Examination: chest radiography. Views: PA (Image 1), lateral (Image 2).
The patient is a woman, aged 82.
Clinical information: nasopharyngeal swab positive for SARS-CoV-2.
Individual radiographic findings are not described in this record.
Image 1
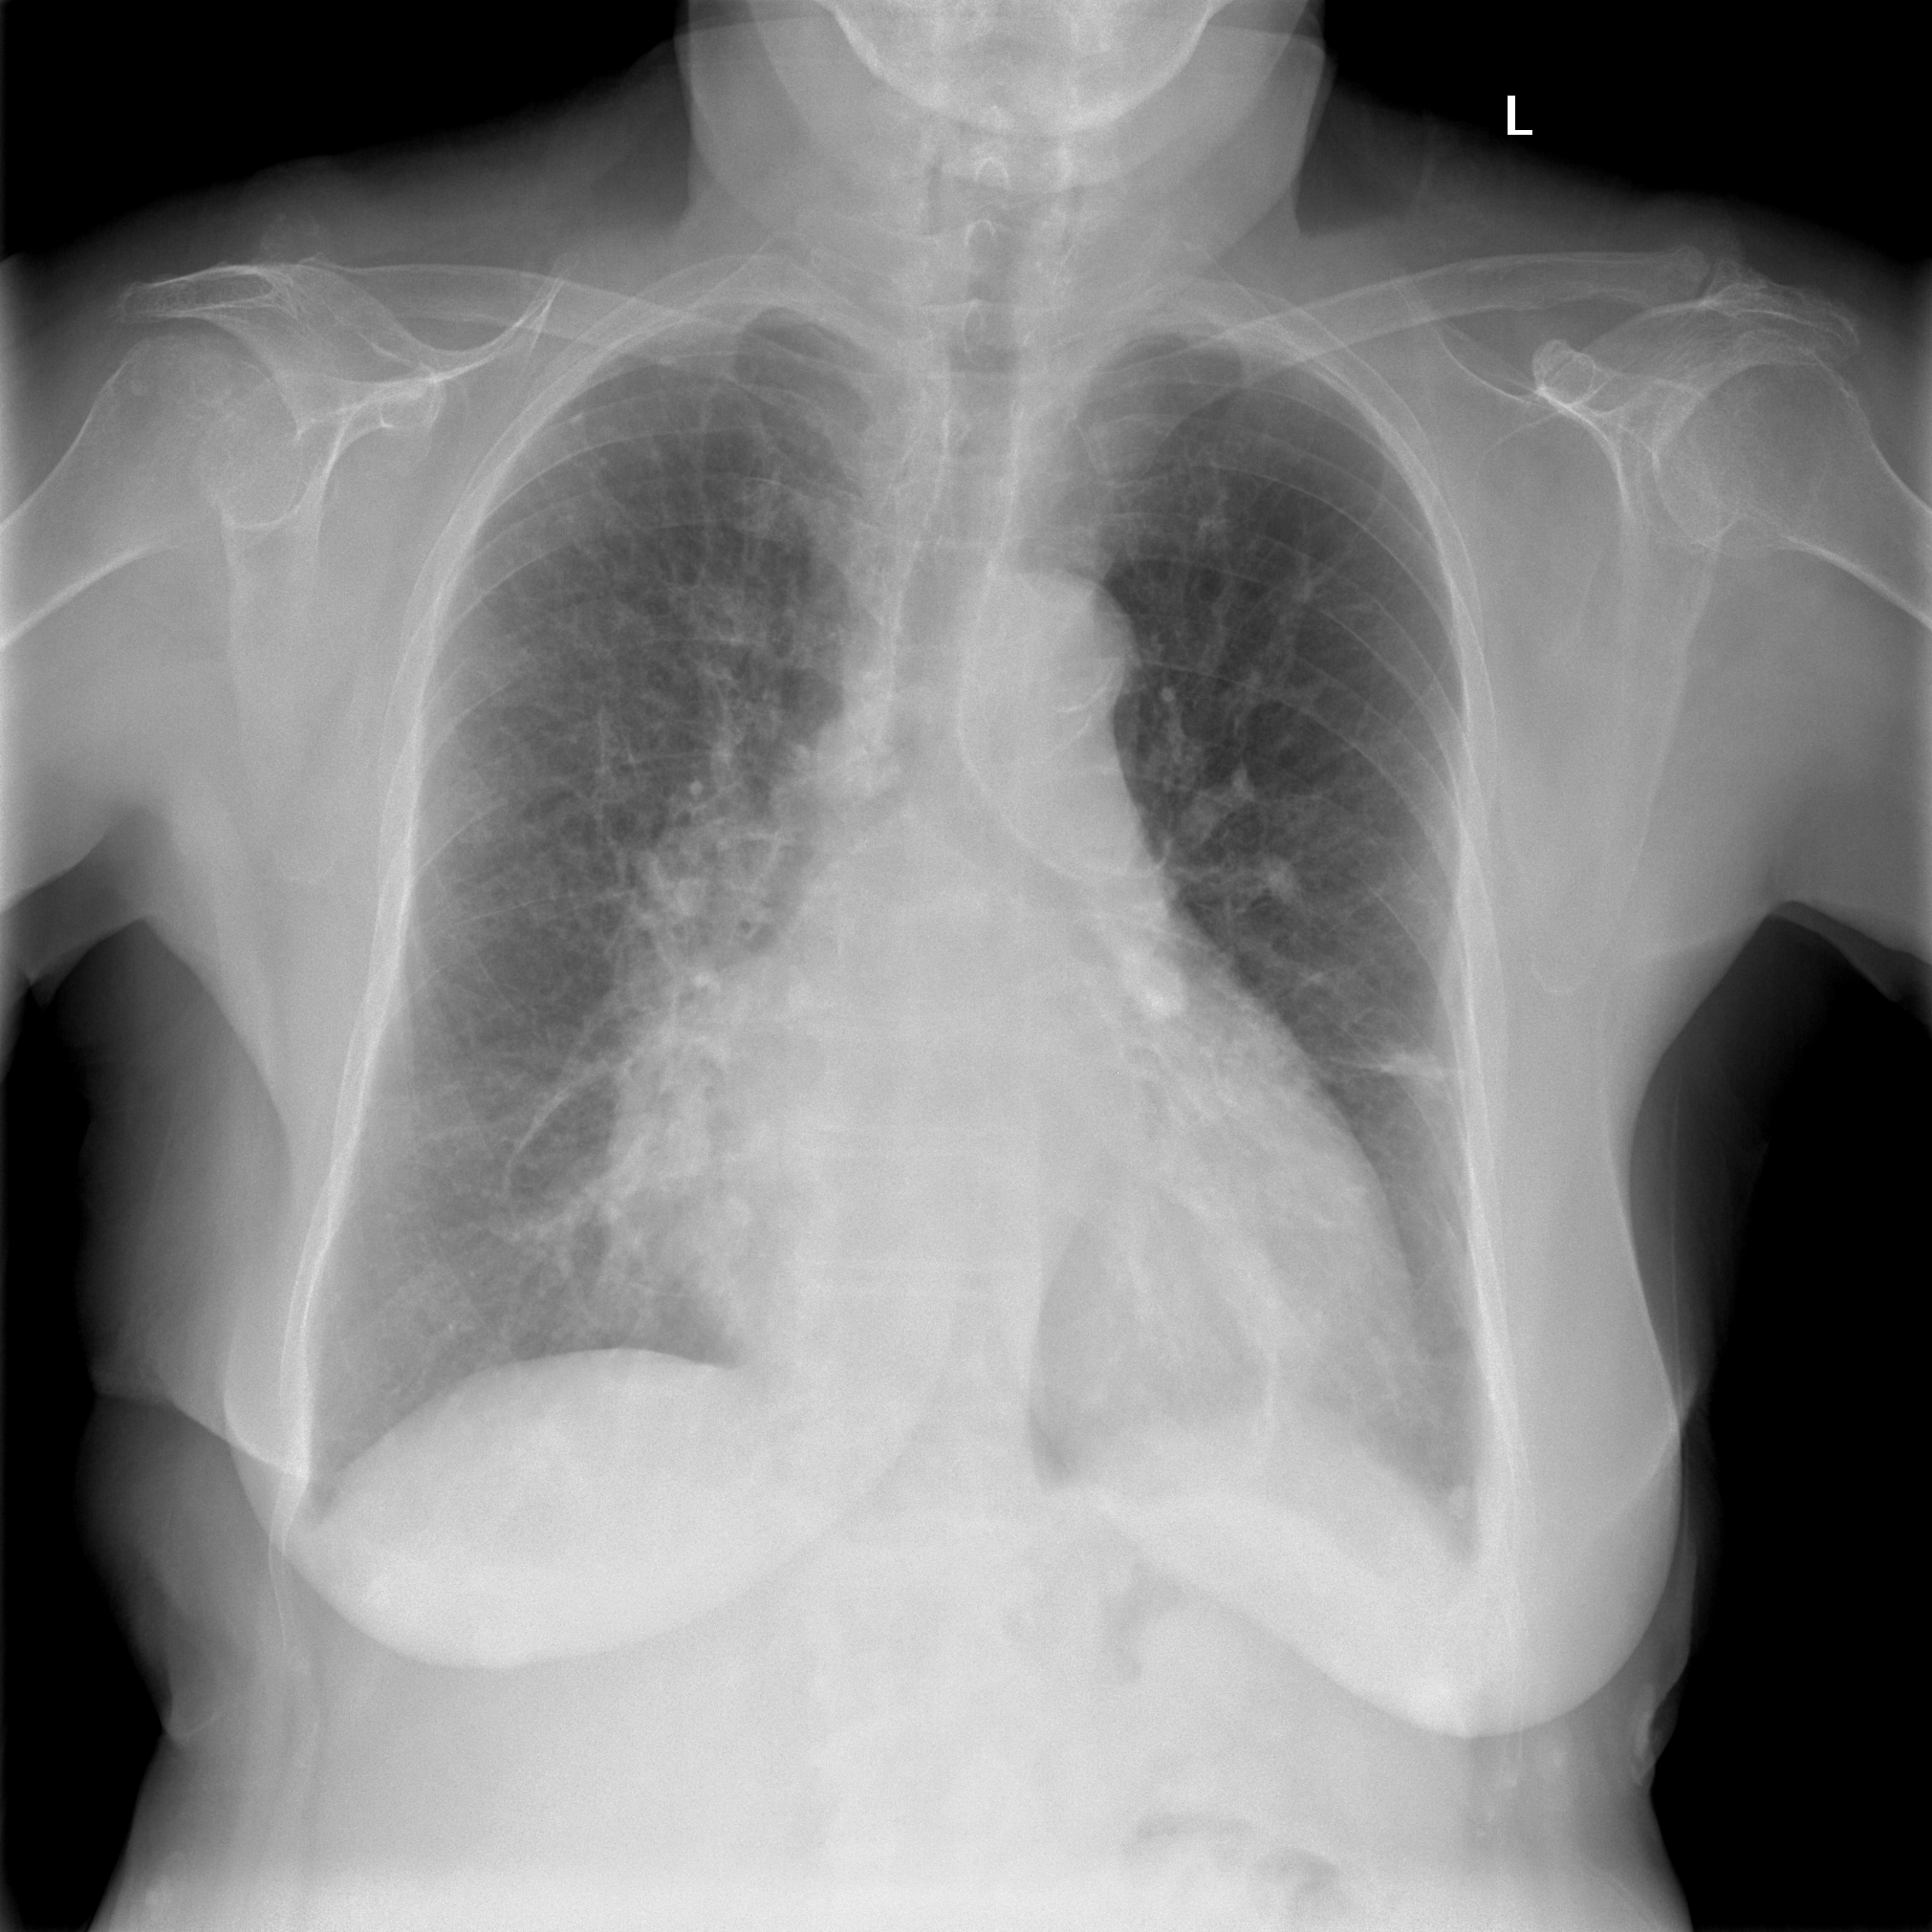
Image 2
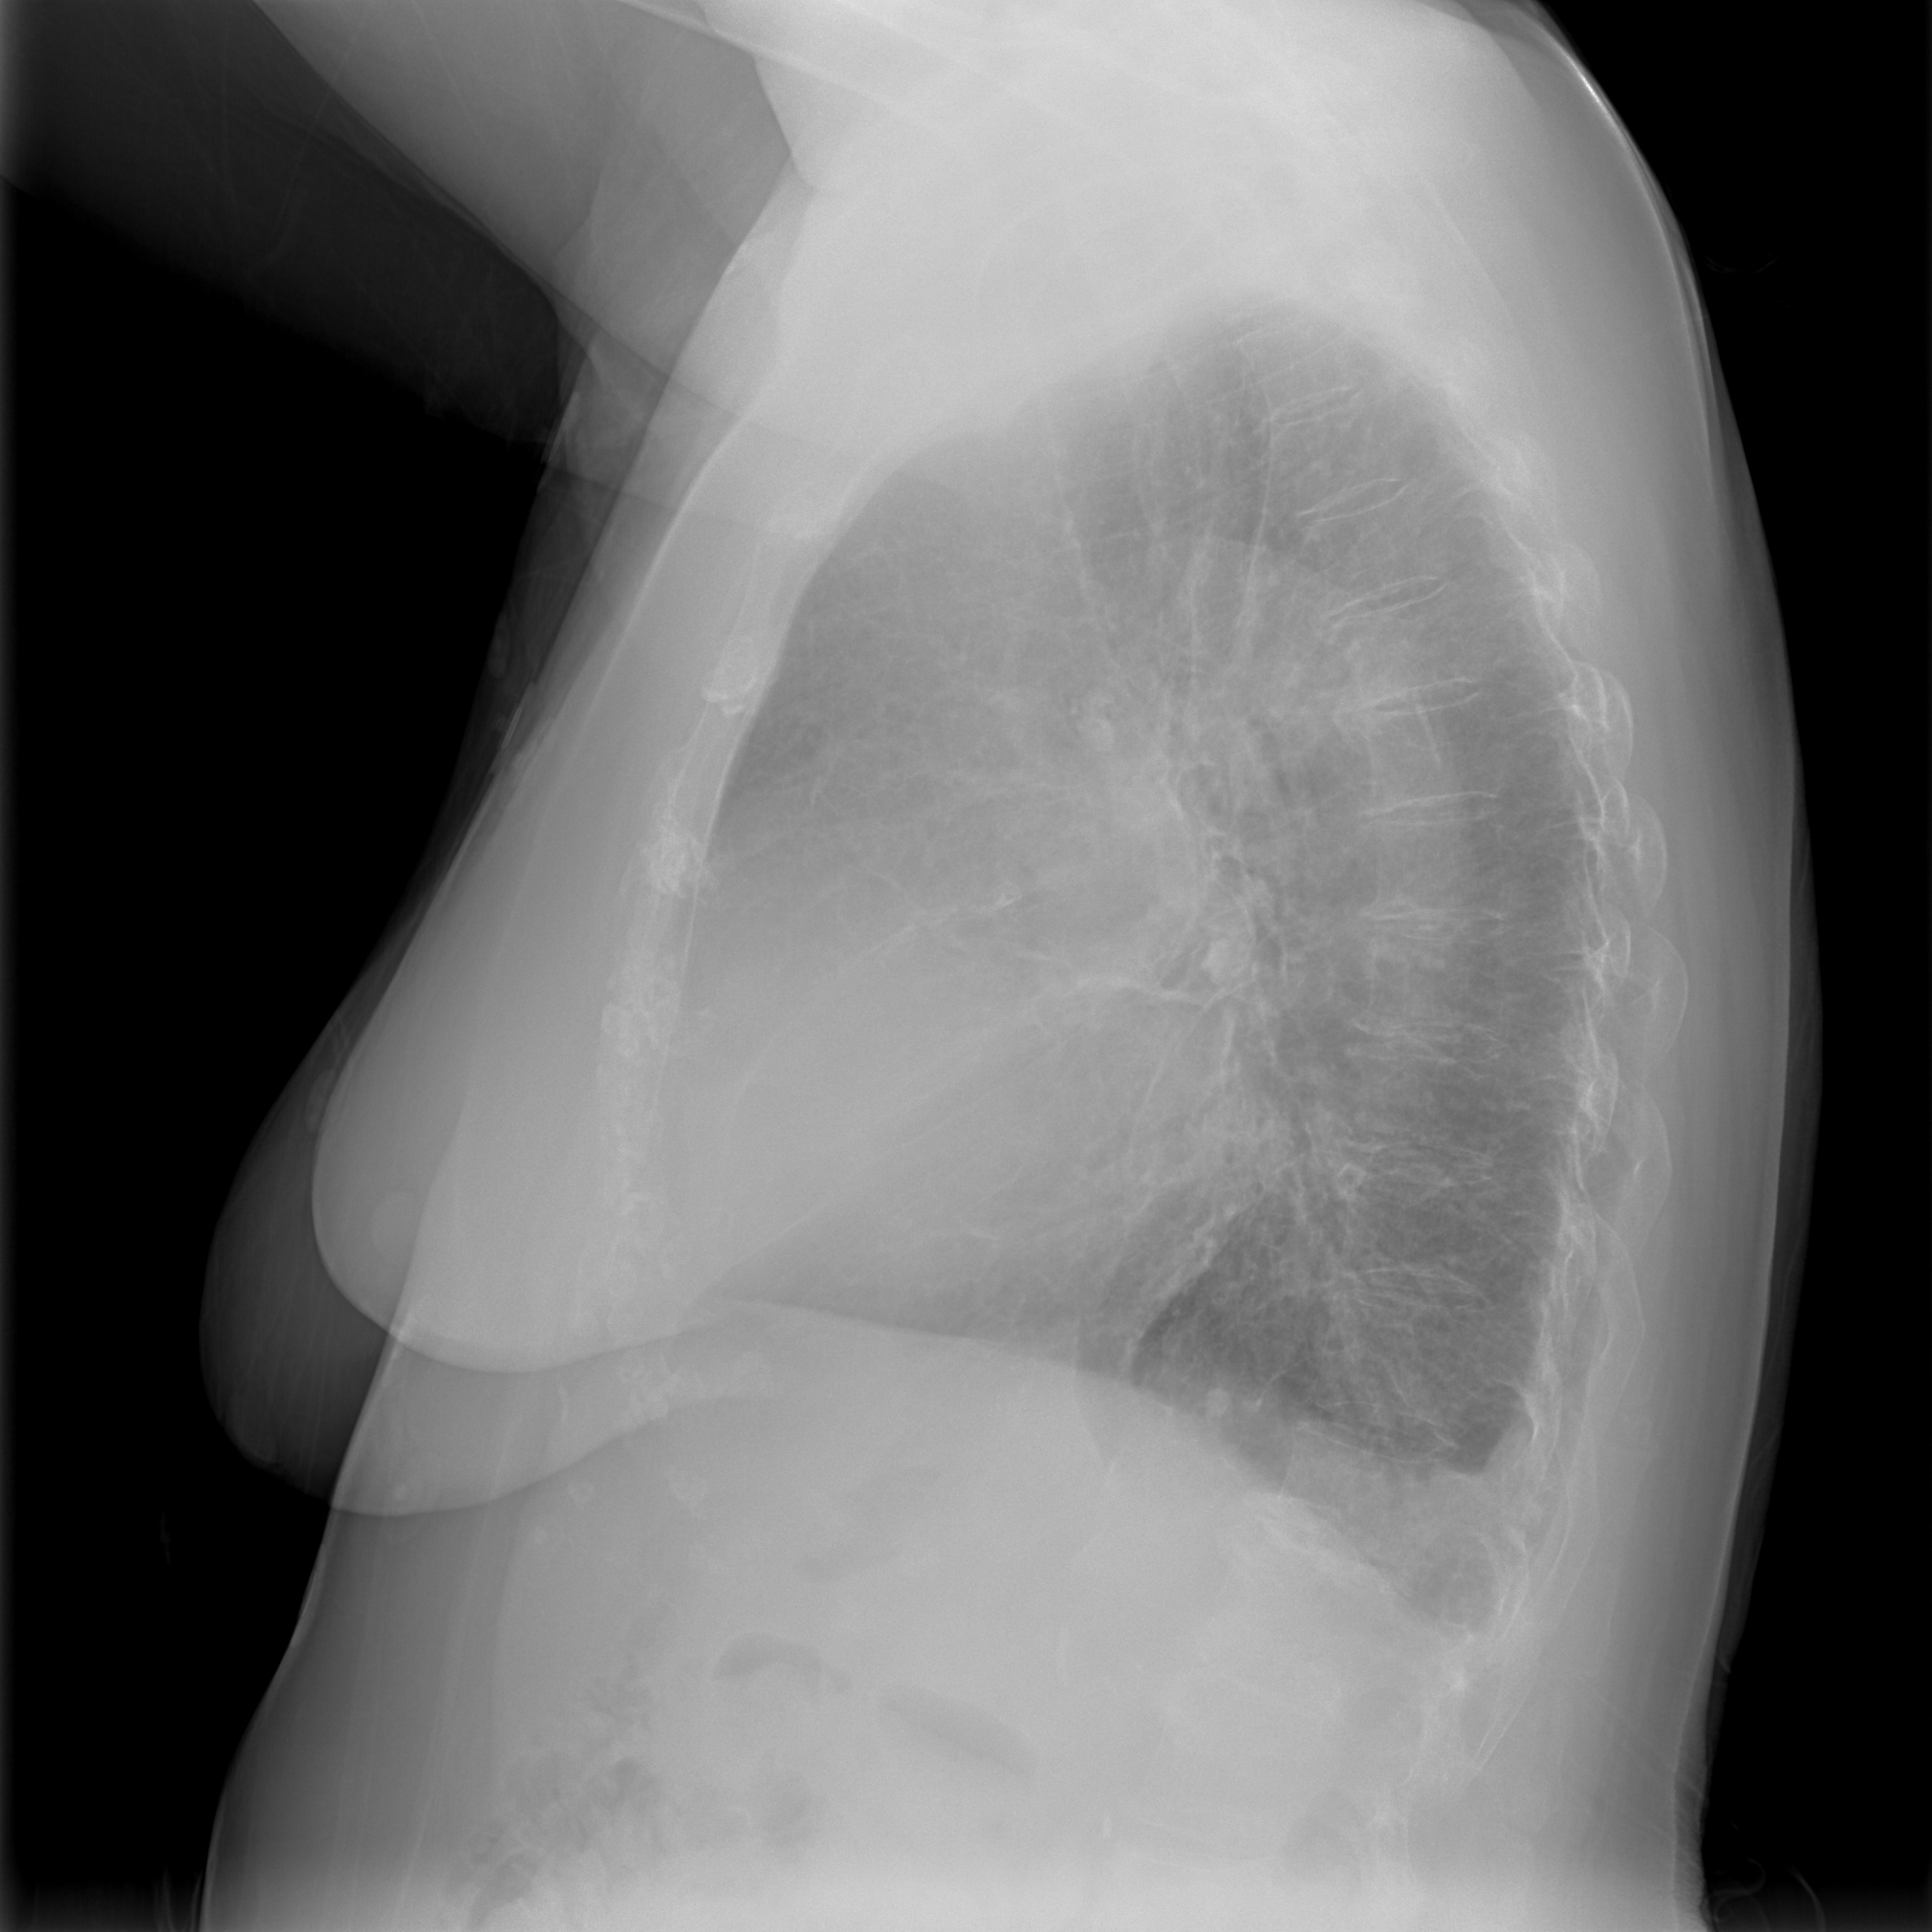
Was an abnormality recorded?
Yes. A radiological abnormality was recorded.